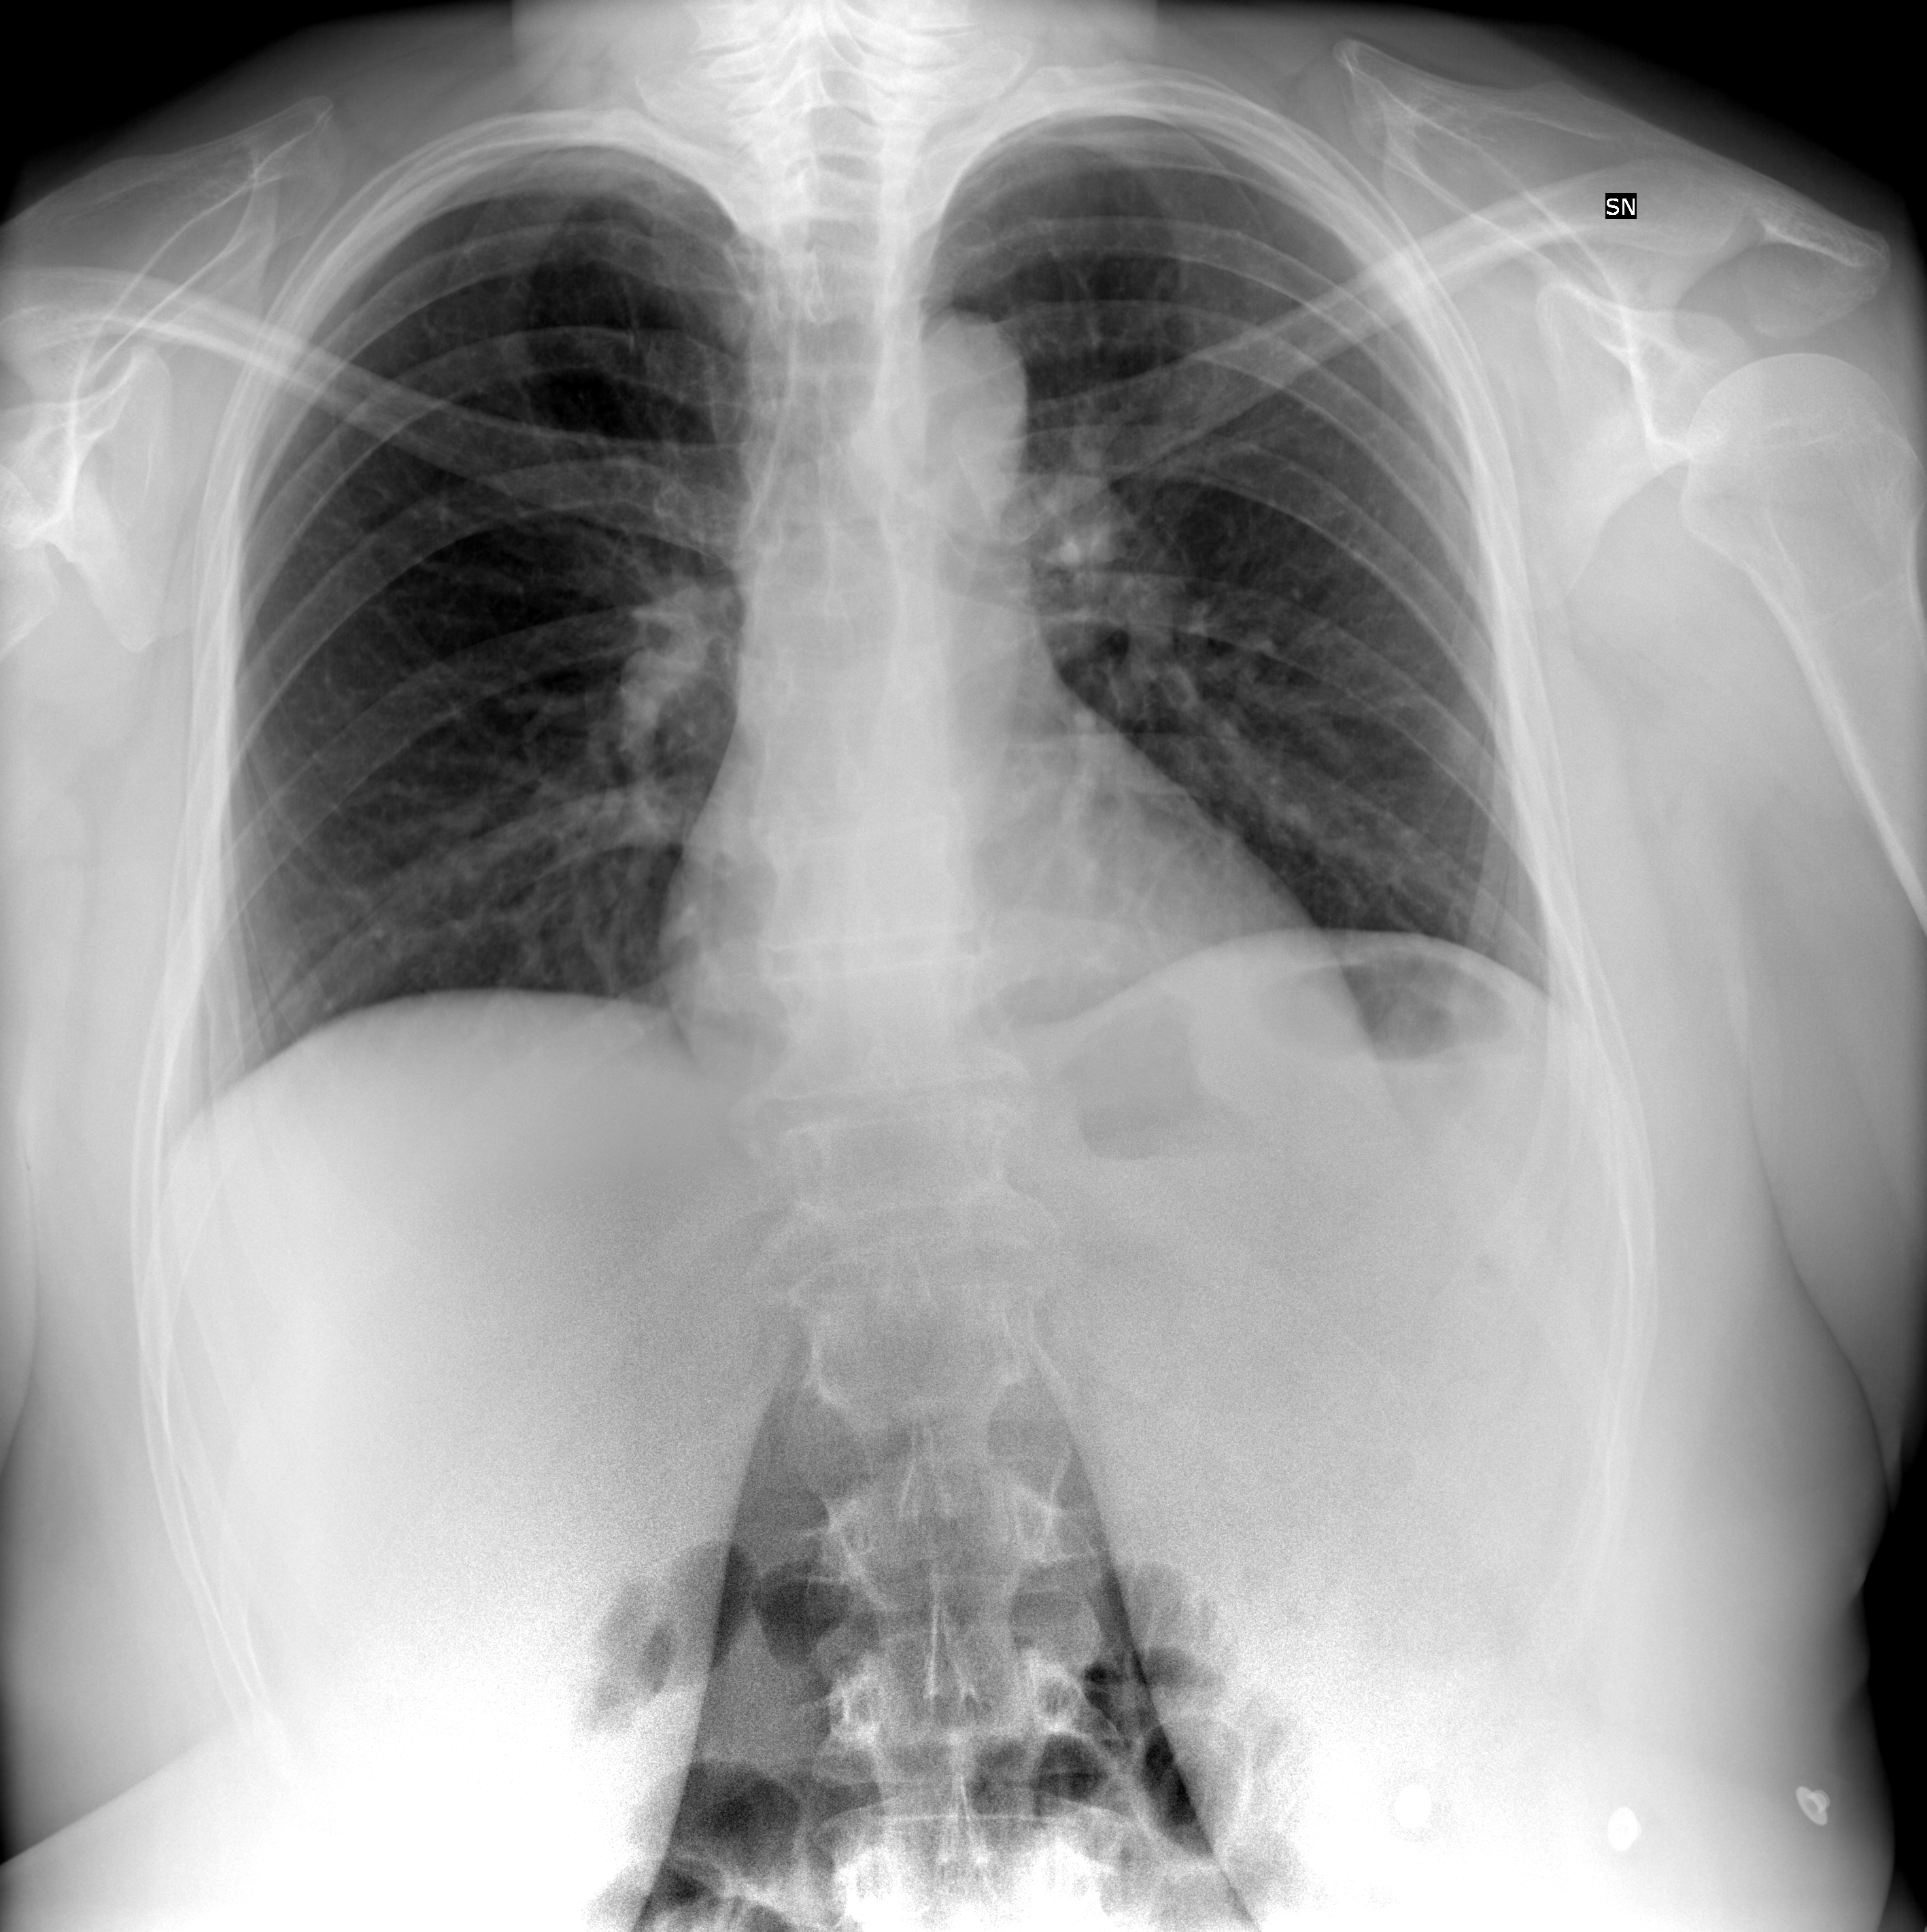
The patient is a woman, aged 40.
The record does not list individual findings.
Examination: chest radiograph, single PA (posteroanterior) view.
The nasopharyngeal swab was negative for SARS-CoV-2.
Radiologists classed the examination as showing no apparent lung pathology.